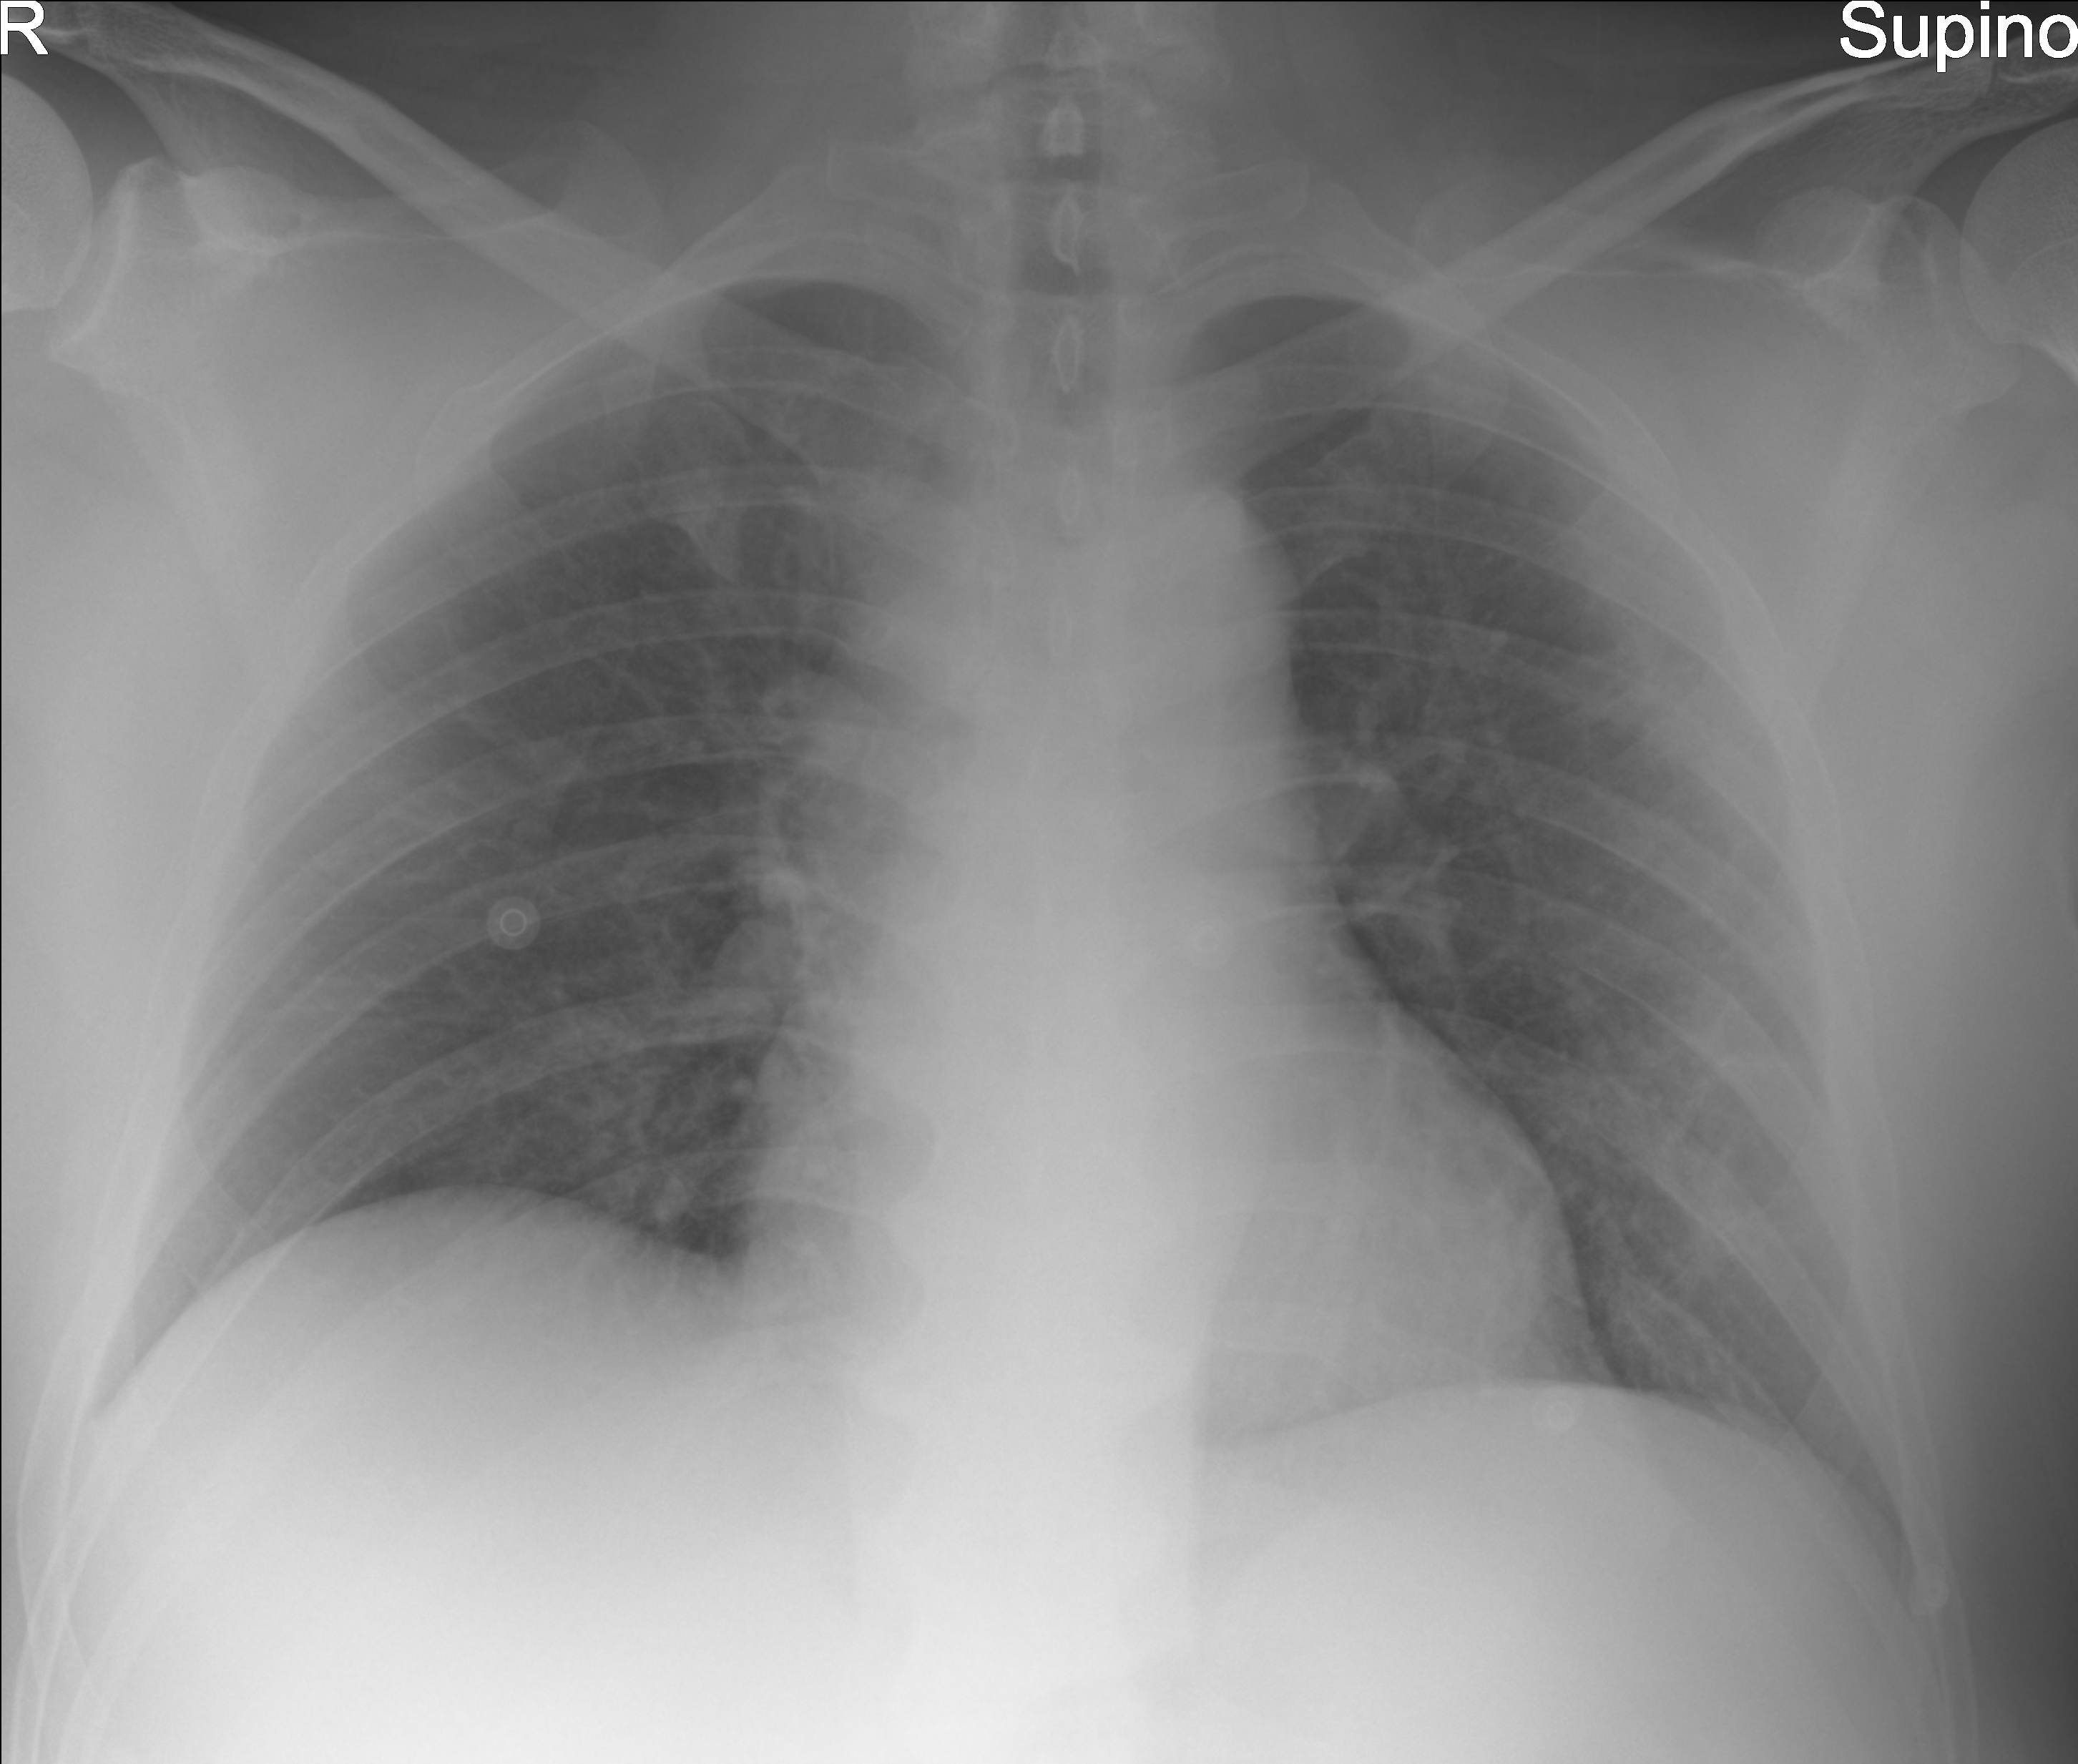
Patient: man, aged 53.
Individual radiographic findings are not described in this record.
Chest radiograph, anteroposterior (AP) view.
A nasopharyngeal swab confirmed SARS-CoV-2 infection in this patient.